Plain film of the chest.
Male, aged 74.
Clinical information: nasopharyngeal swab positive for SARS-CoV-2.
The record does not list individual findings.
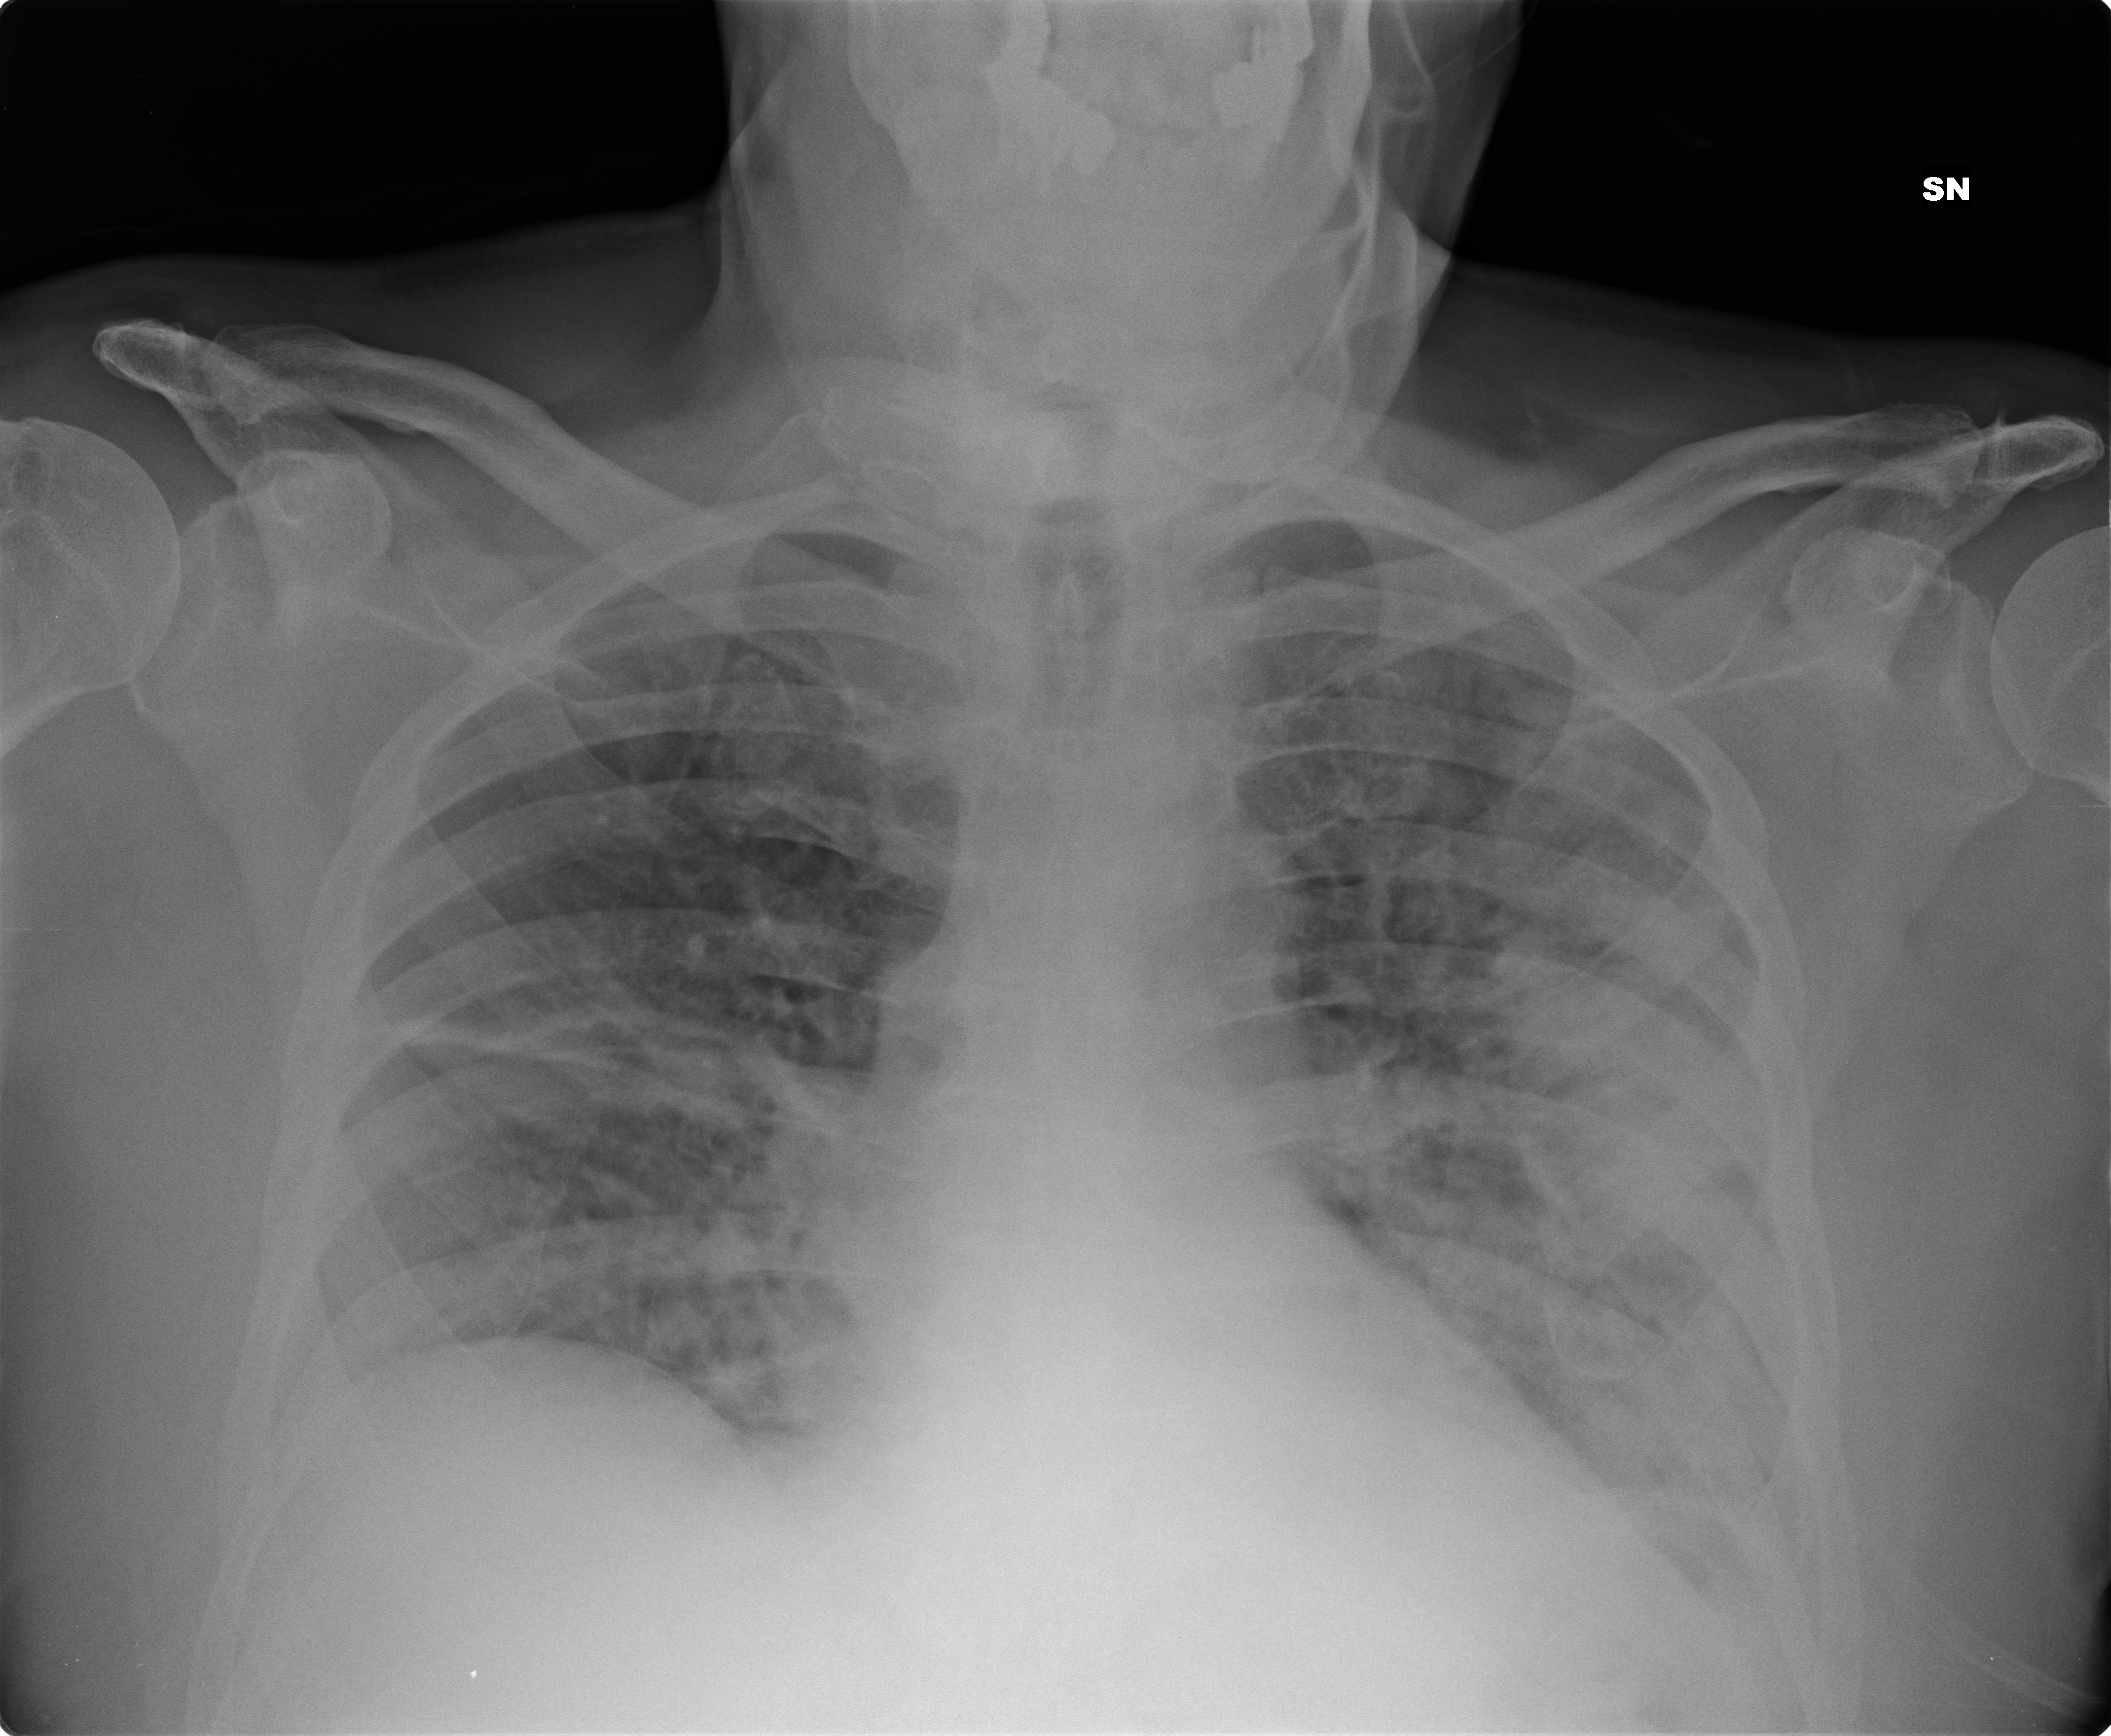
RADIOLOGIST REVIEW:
Radiological finding recorded.